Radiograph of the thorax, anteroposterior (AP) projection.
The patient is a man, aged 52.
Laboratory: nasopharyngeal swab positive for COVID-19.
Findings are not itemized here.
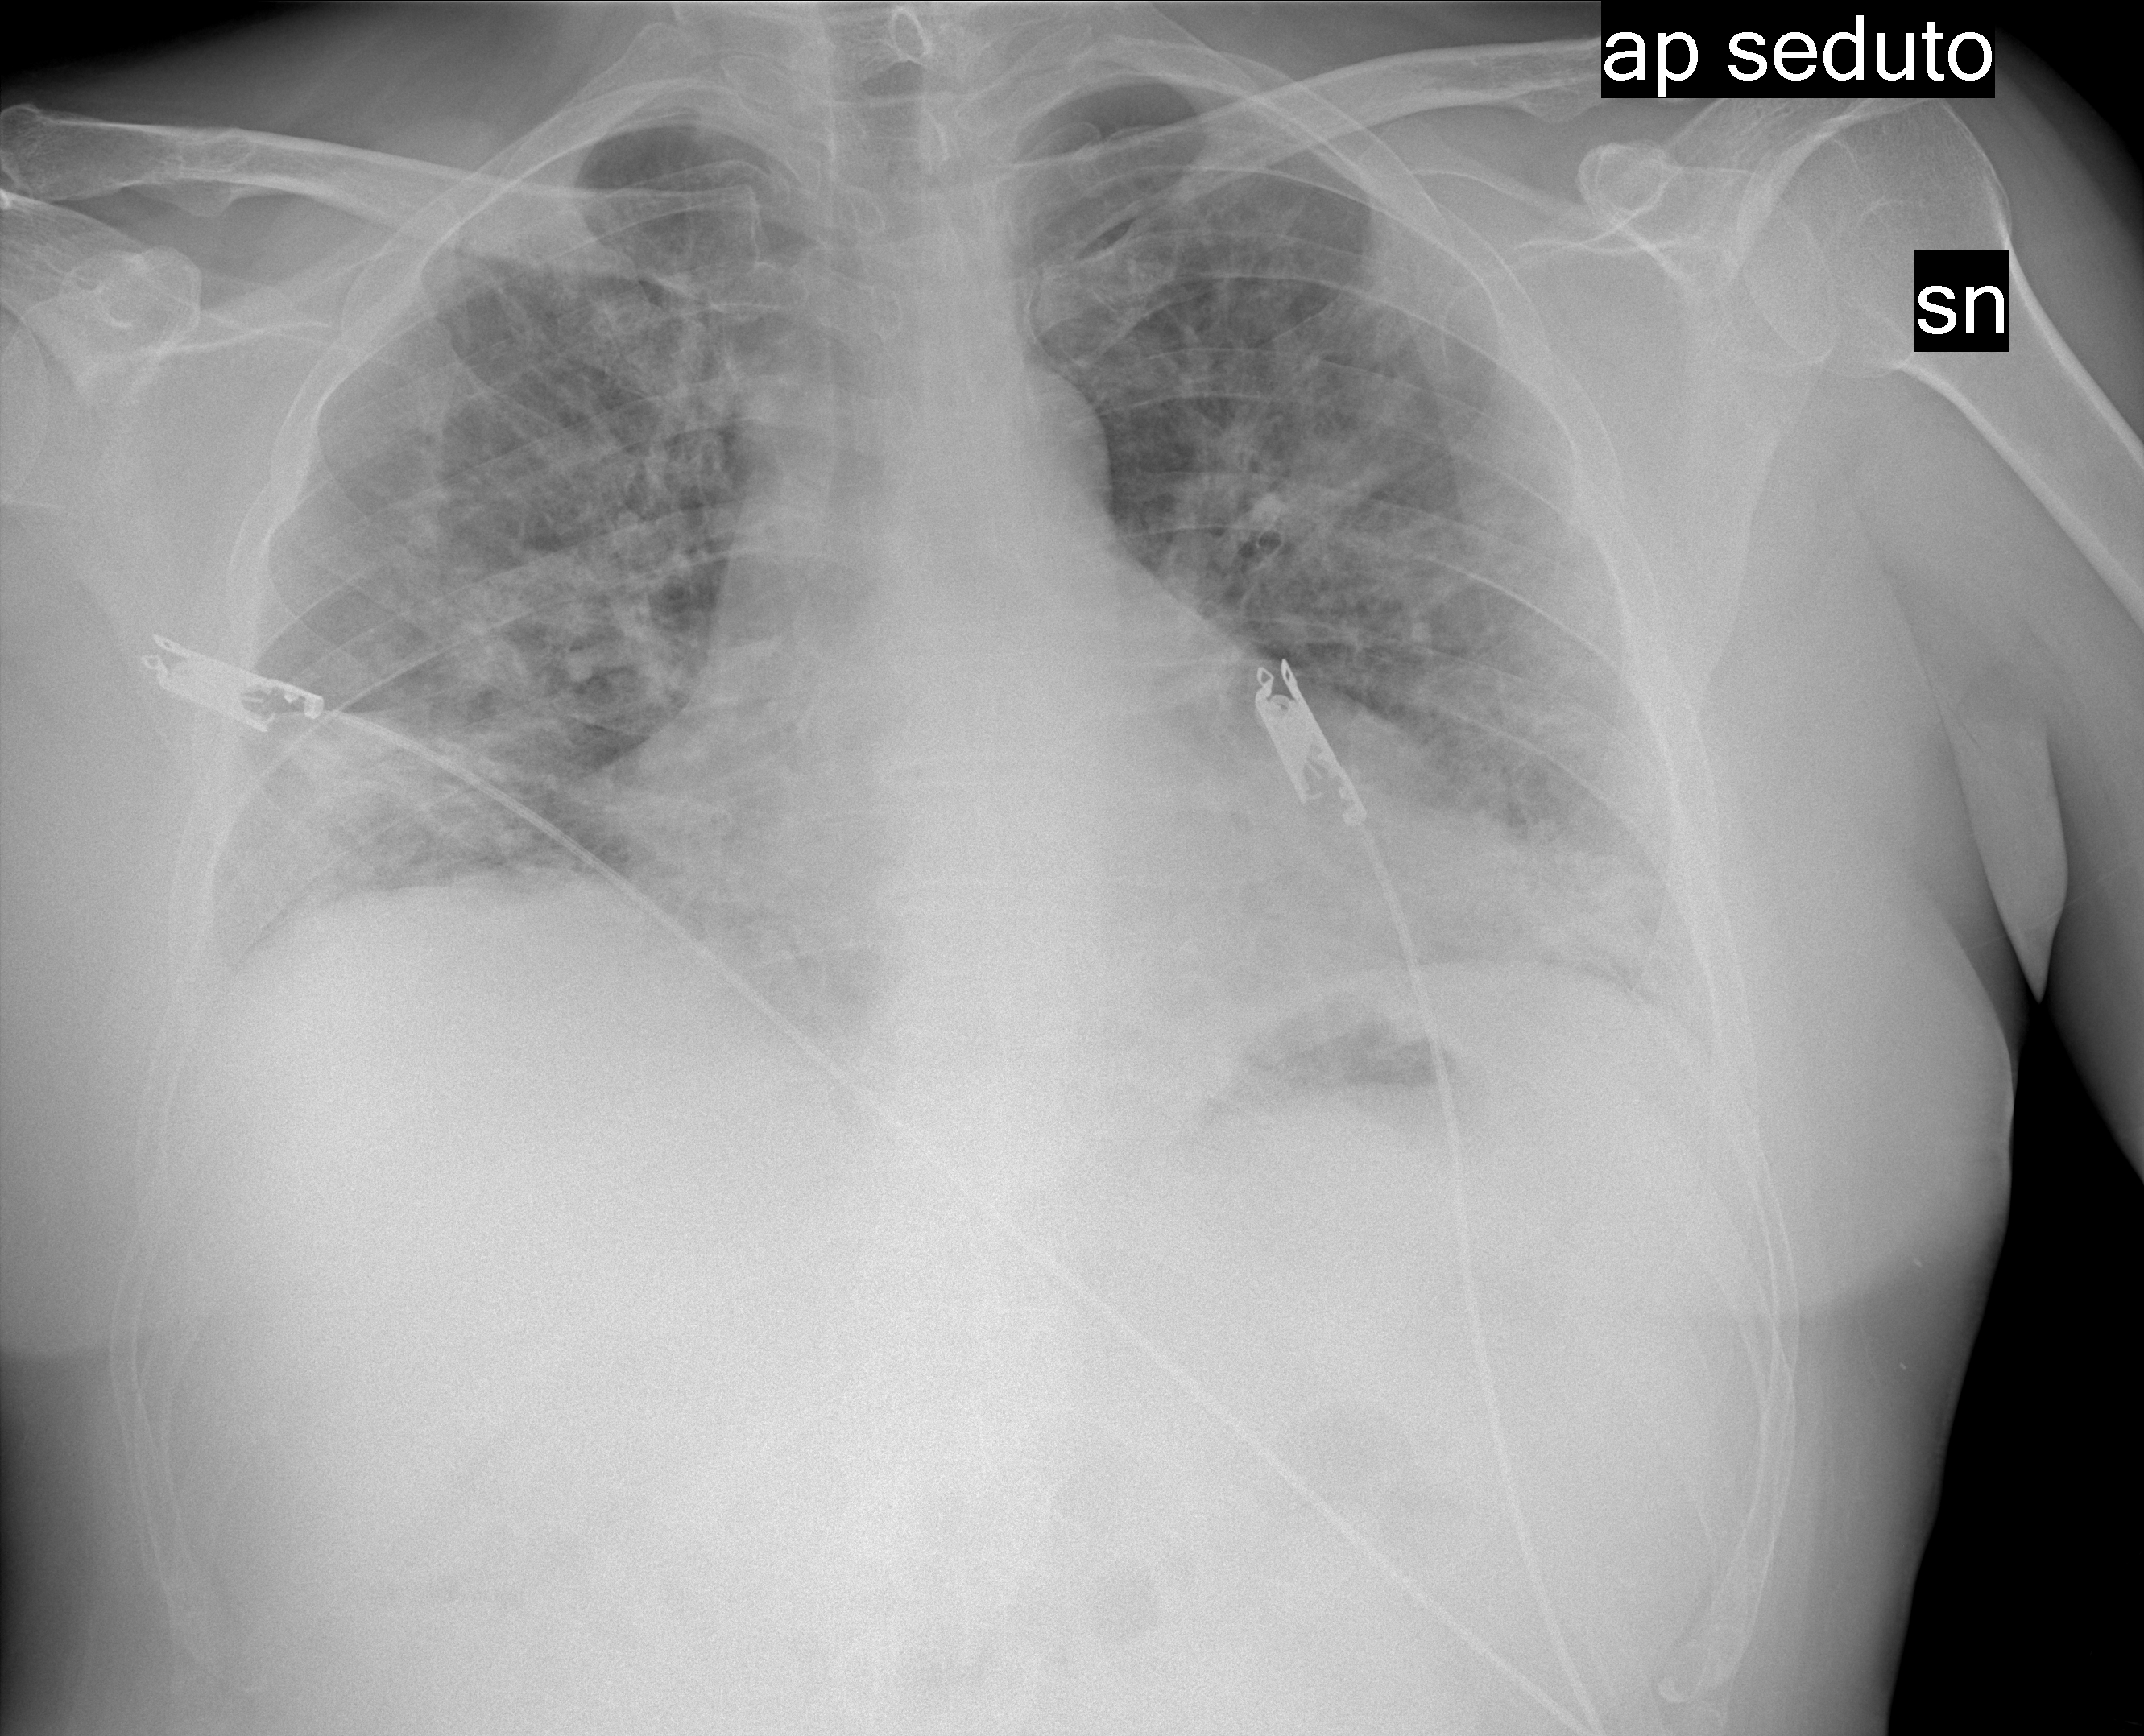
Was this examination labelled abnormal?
Yes. Radiologists classed the examination as showing a radiological finding.